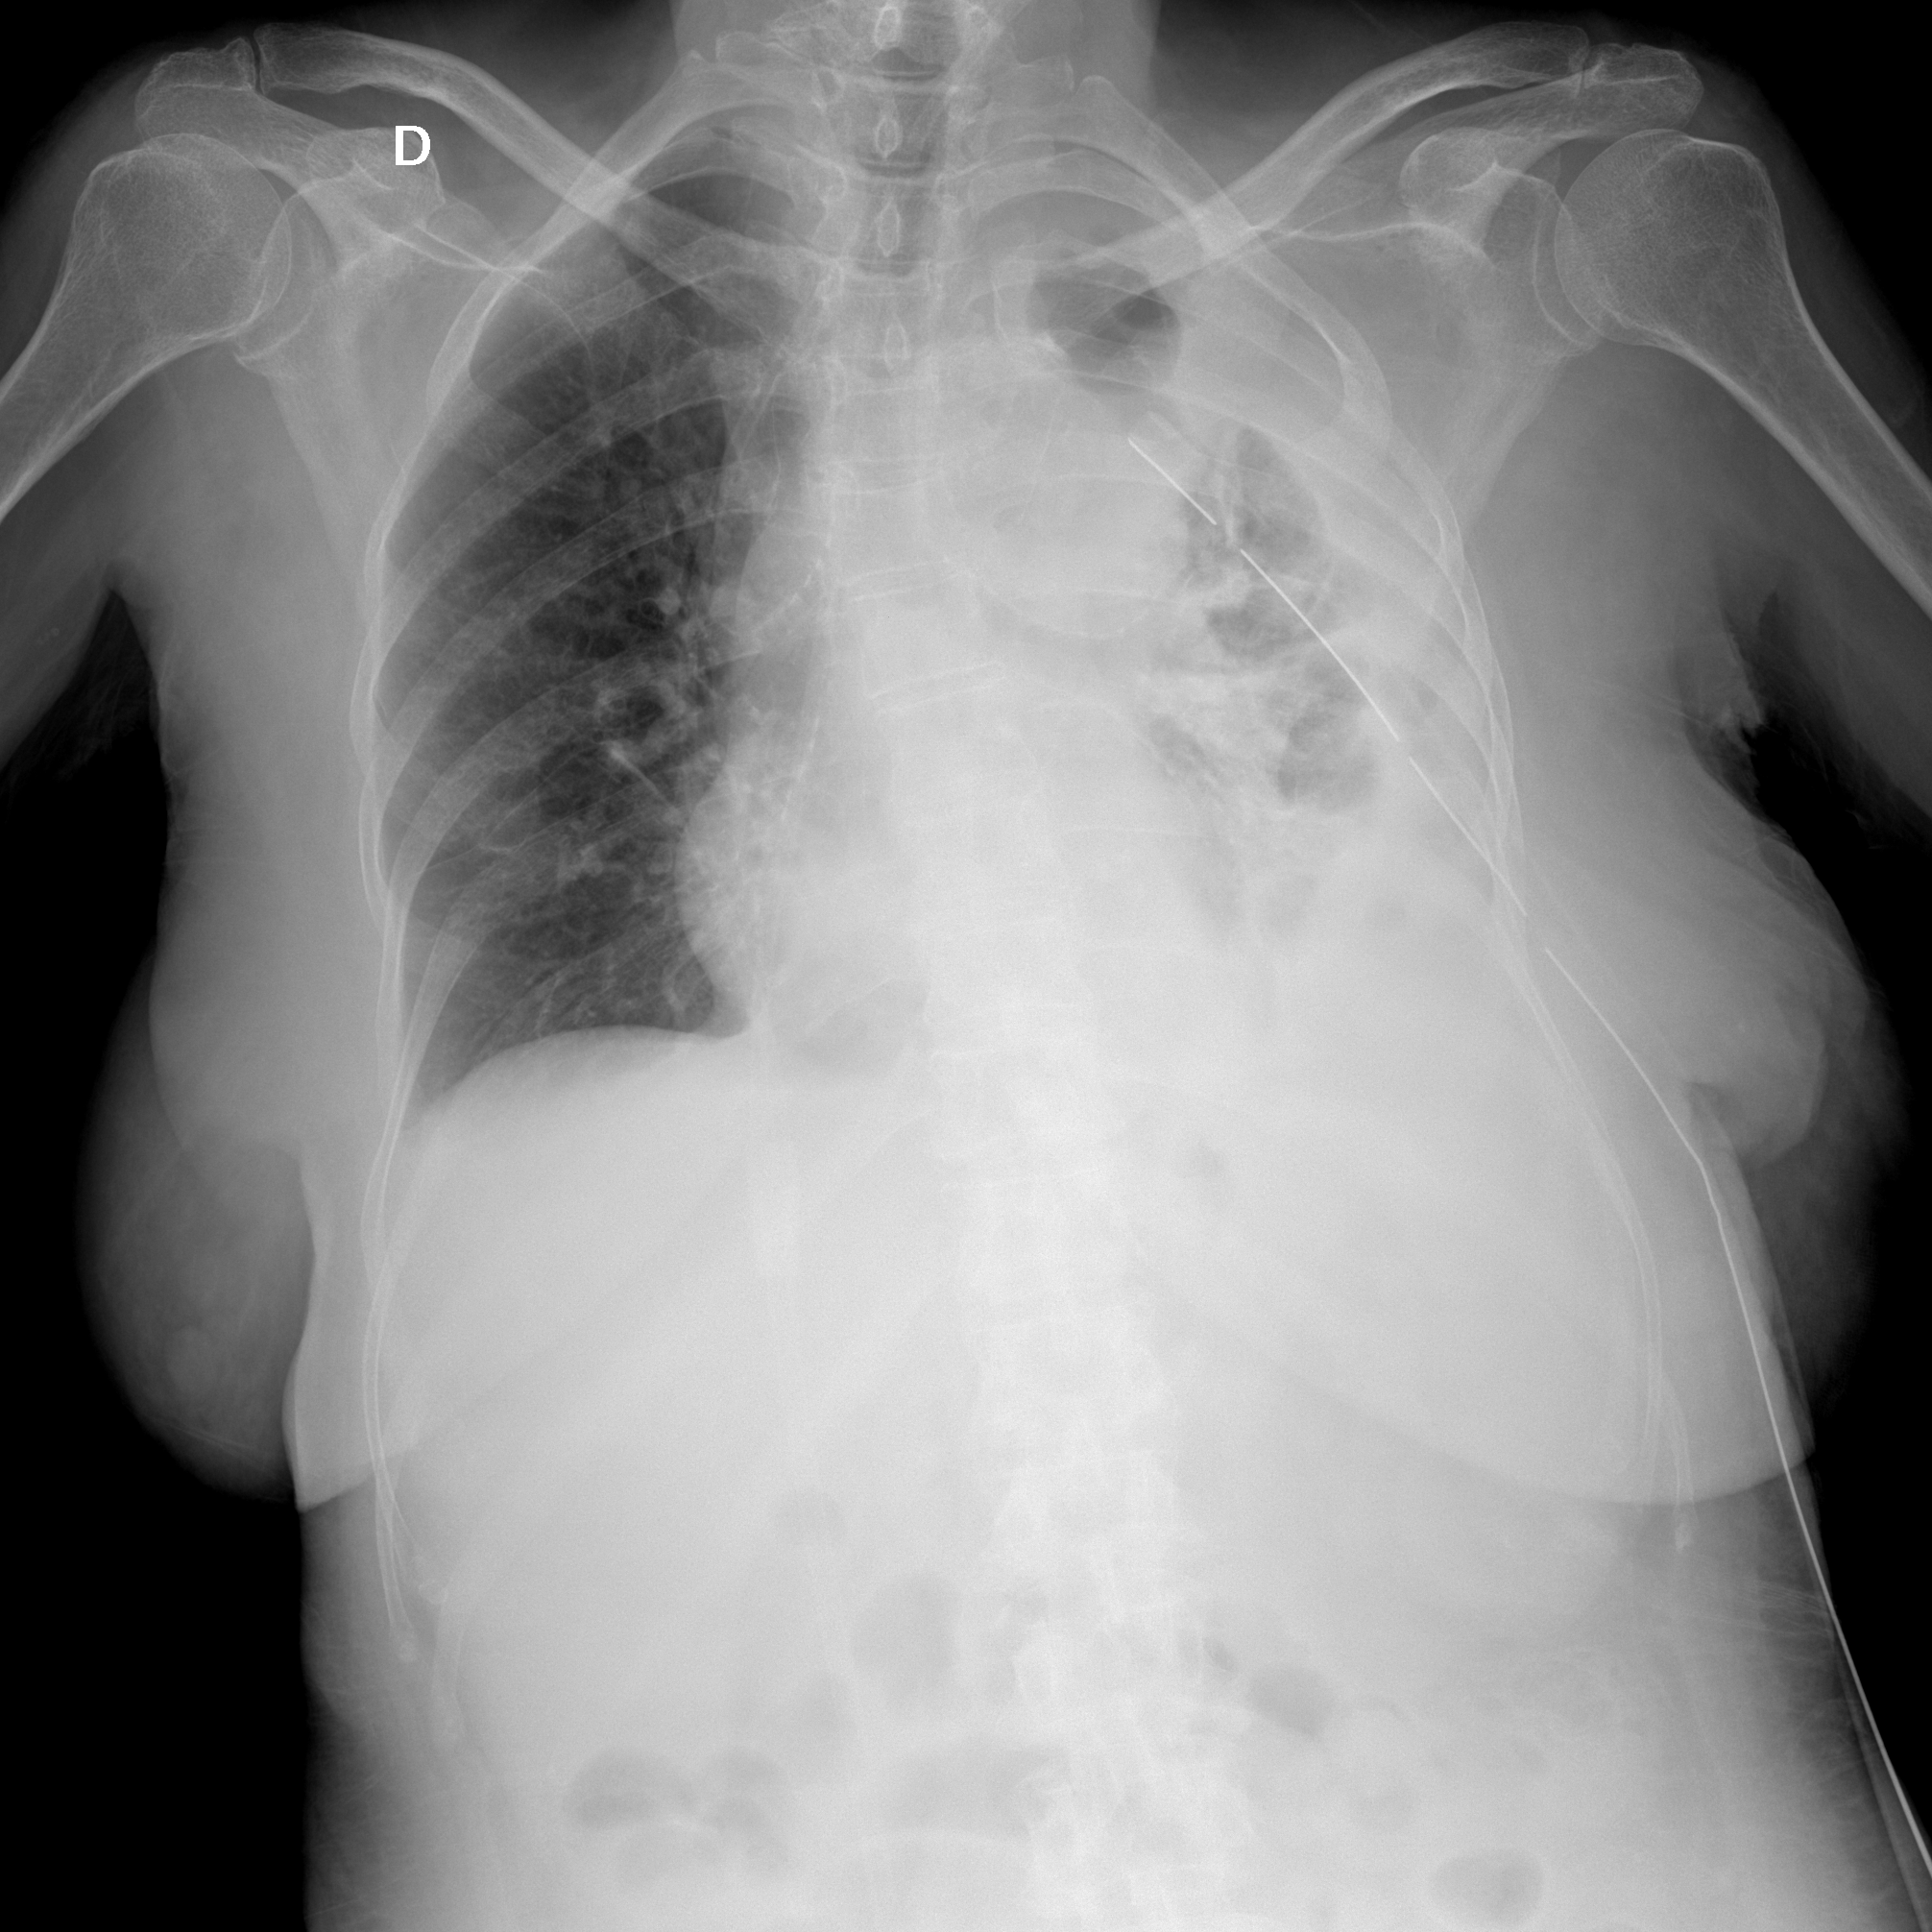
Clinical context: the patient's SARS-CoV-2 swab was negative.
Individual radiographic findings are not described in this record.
Study: CXR
View: AP (anteroposterior)
Finding label: abnormal finding present